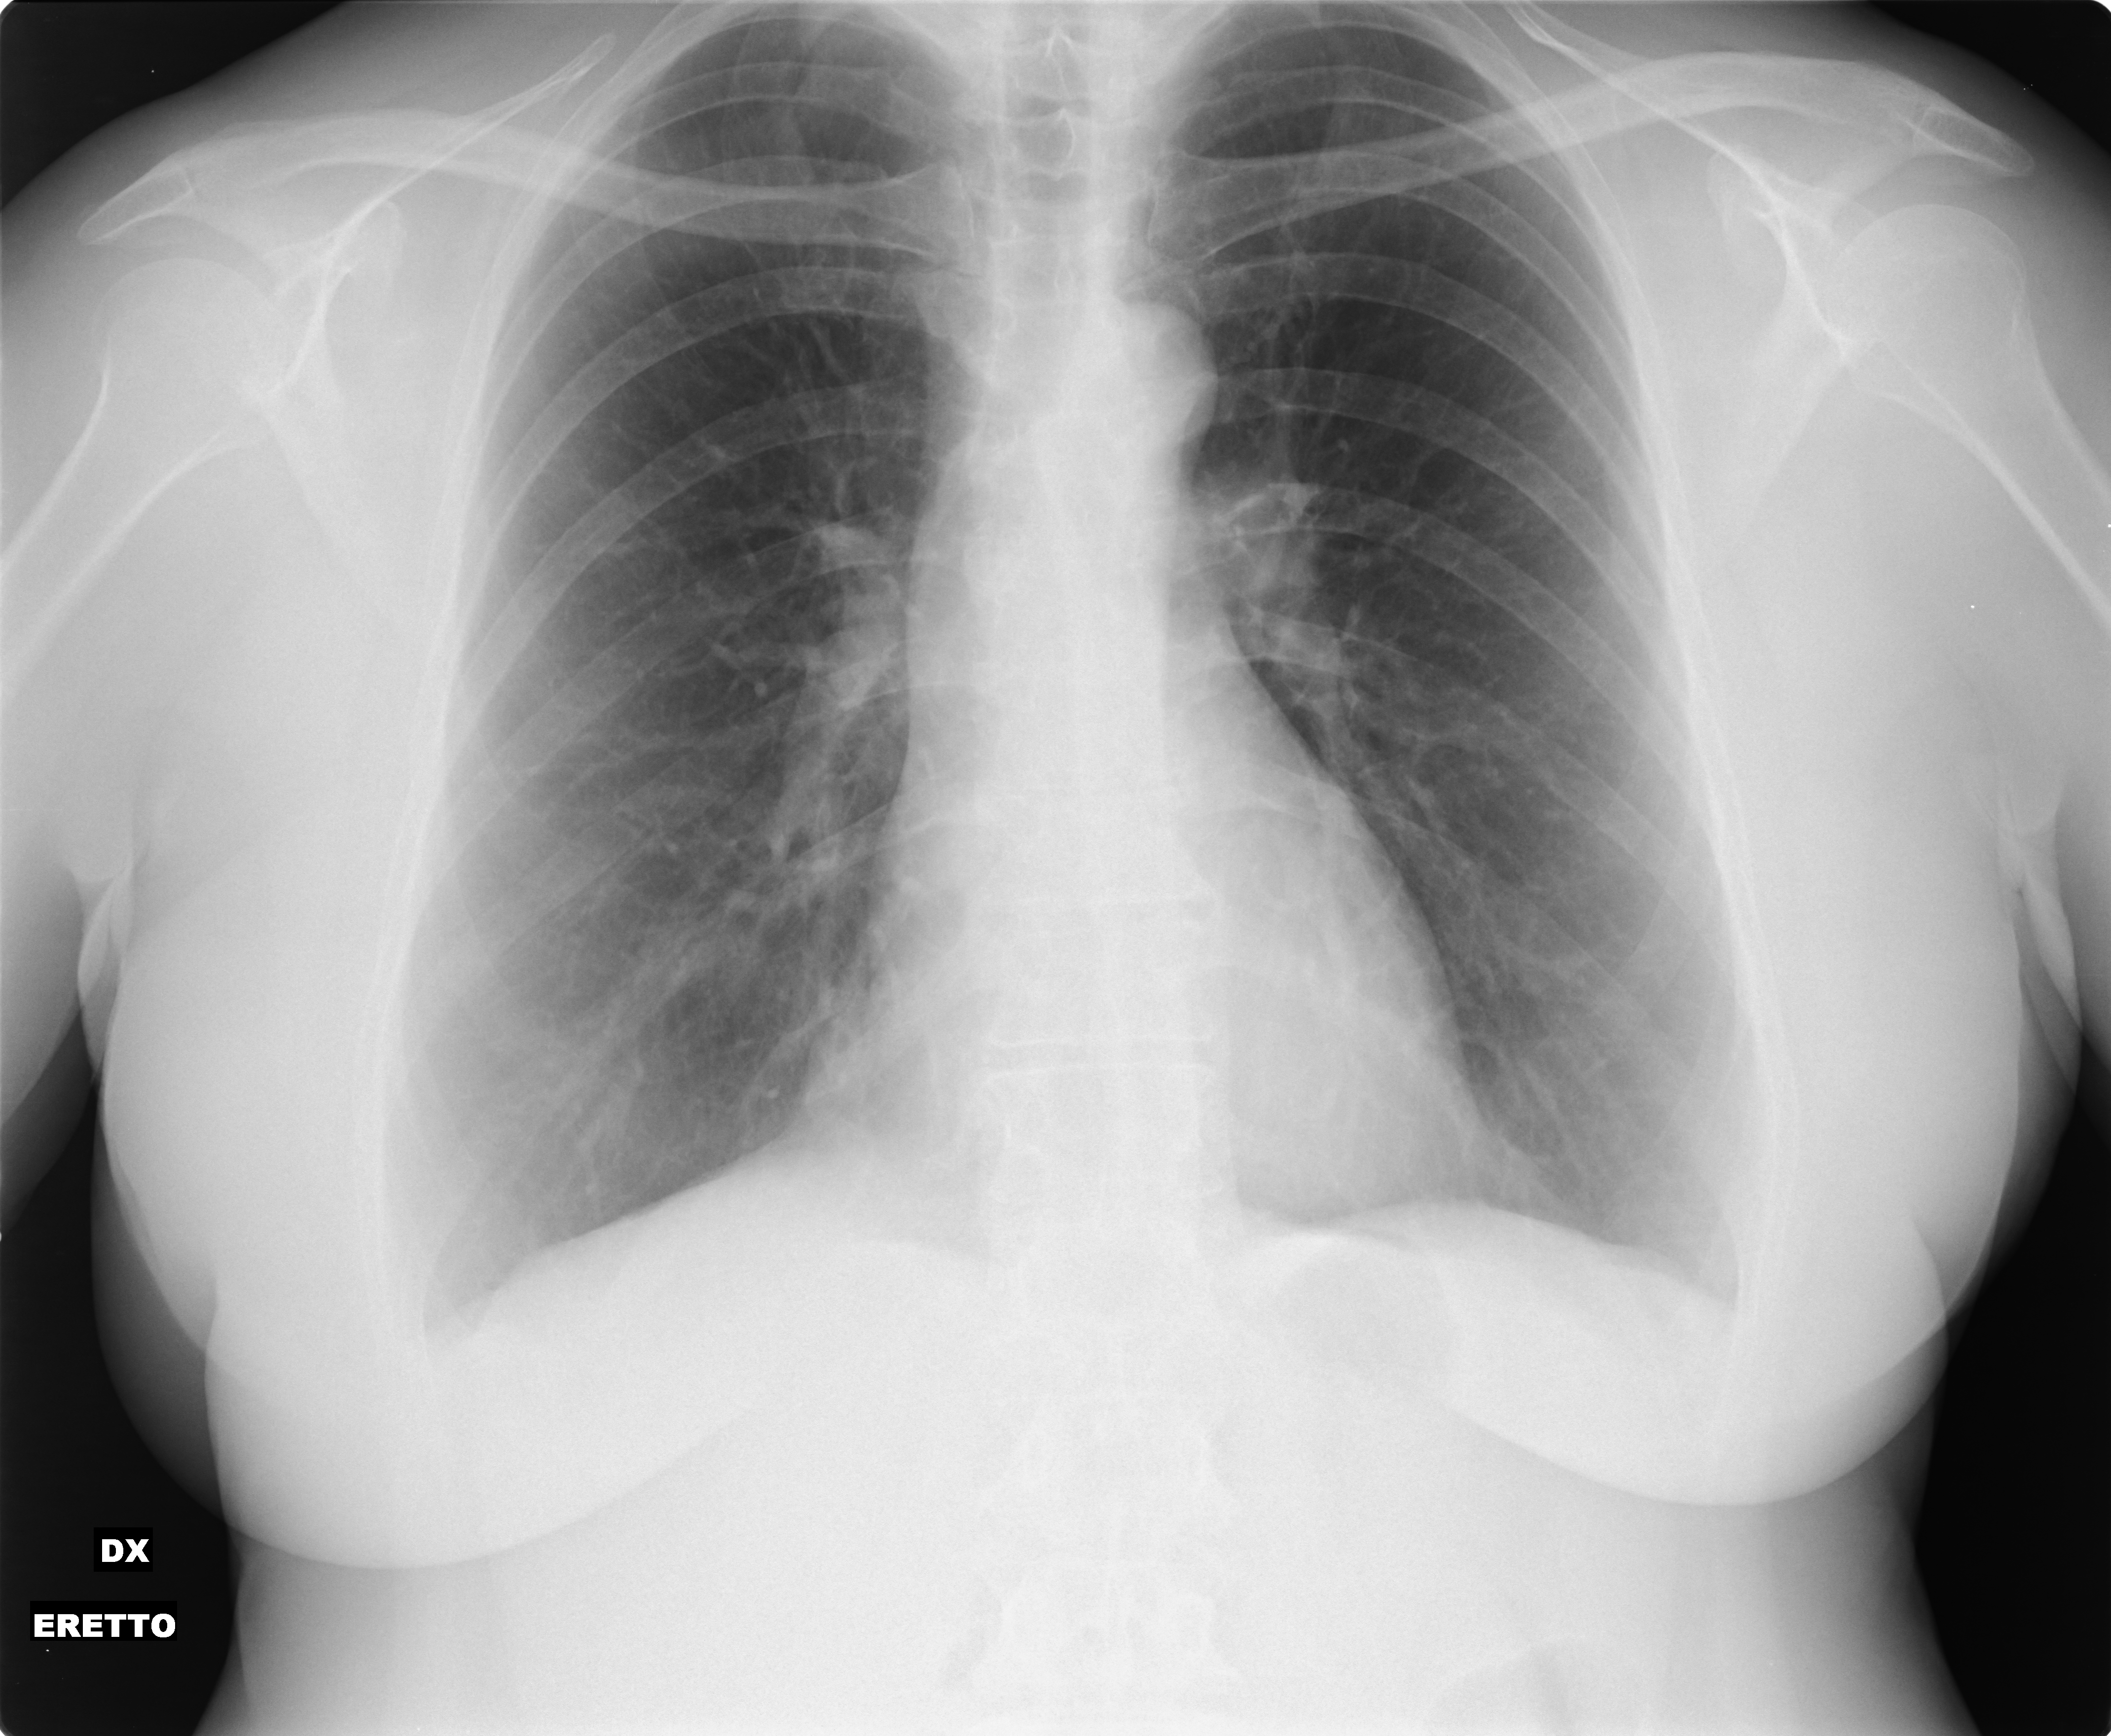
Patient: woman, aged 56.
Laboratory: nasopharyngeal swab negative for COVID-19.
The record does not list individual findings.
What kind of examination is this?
Radiograph of the thorax.
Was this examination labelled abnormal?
Yes. On radiologist review, at least one radiological finding was present.